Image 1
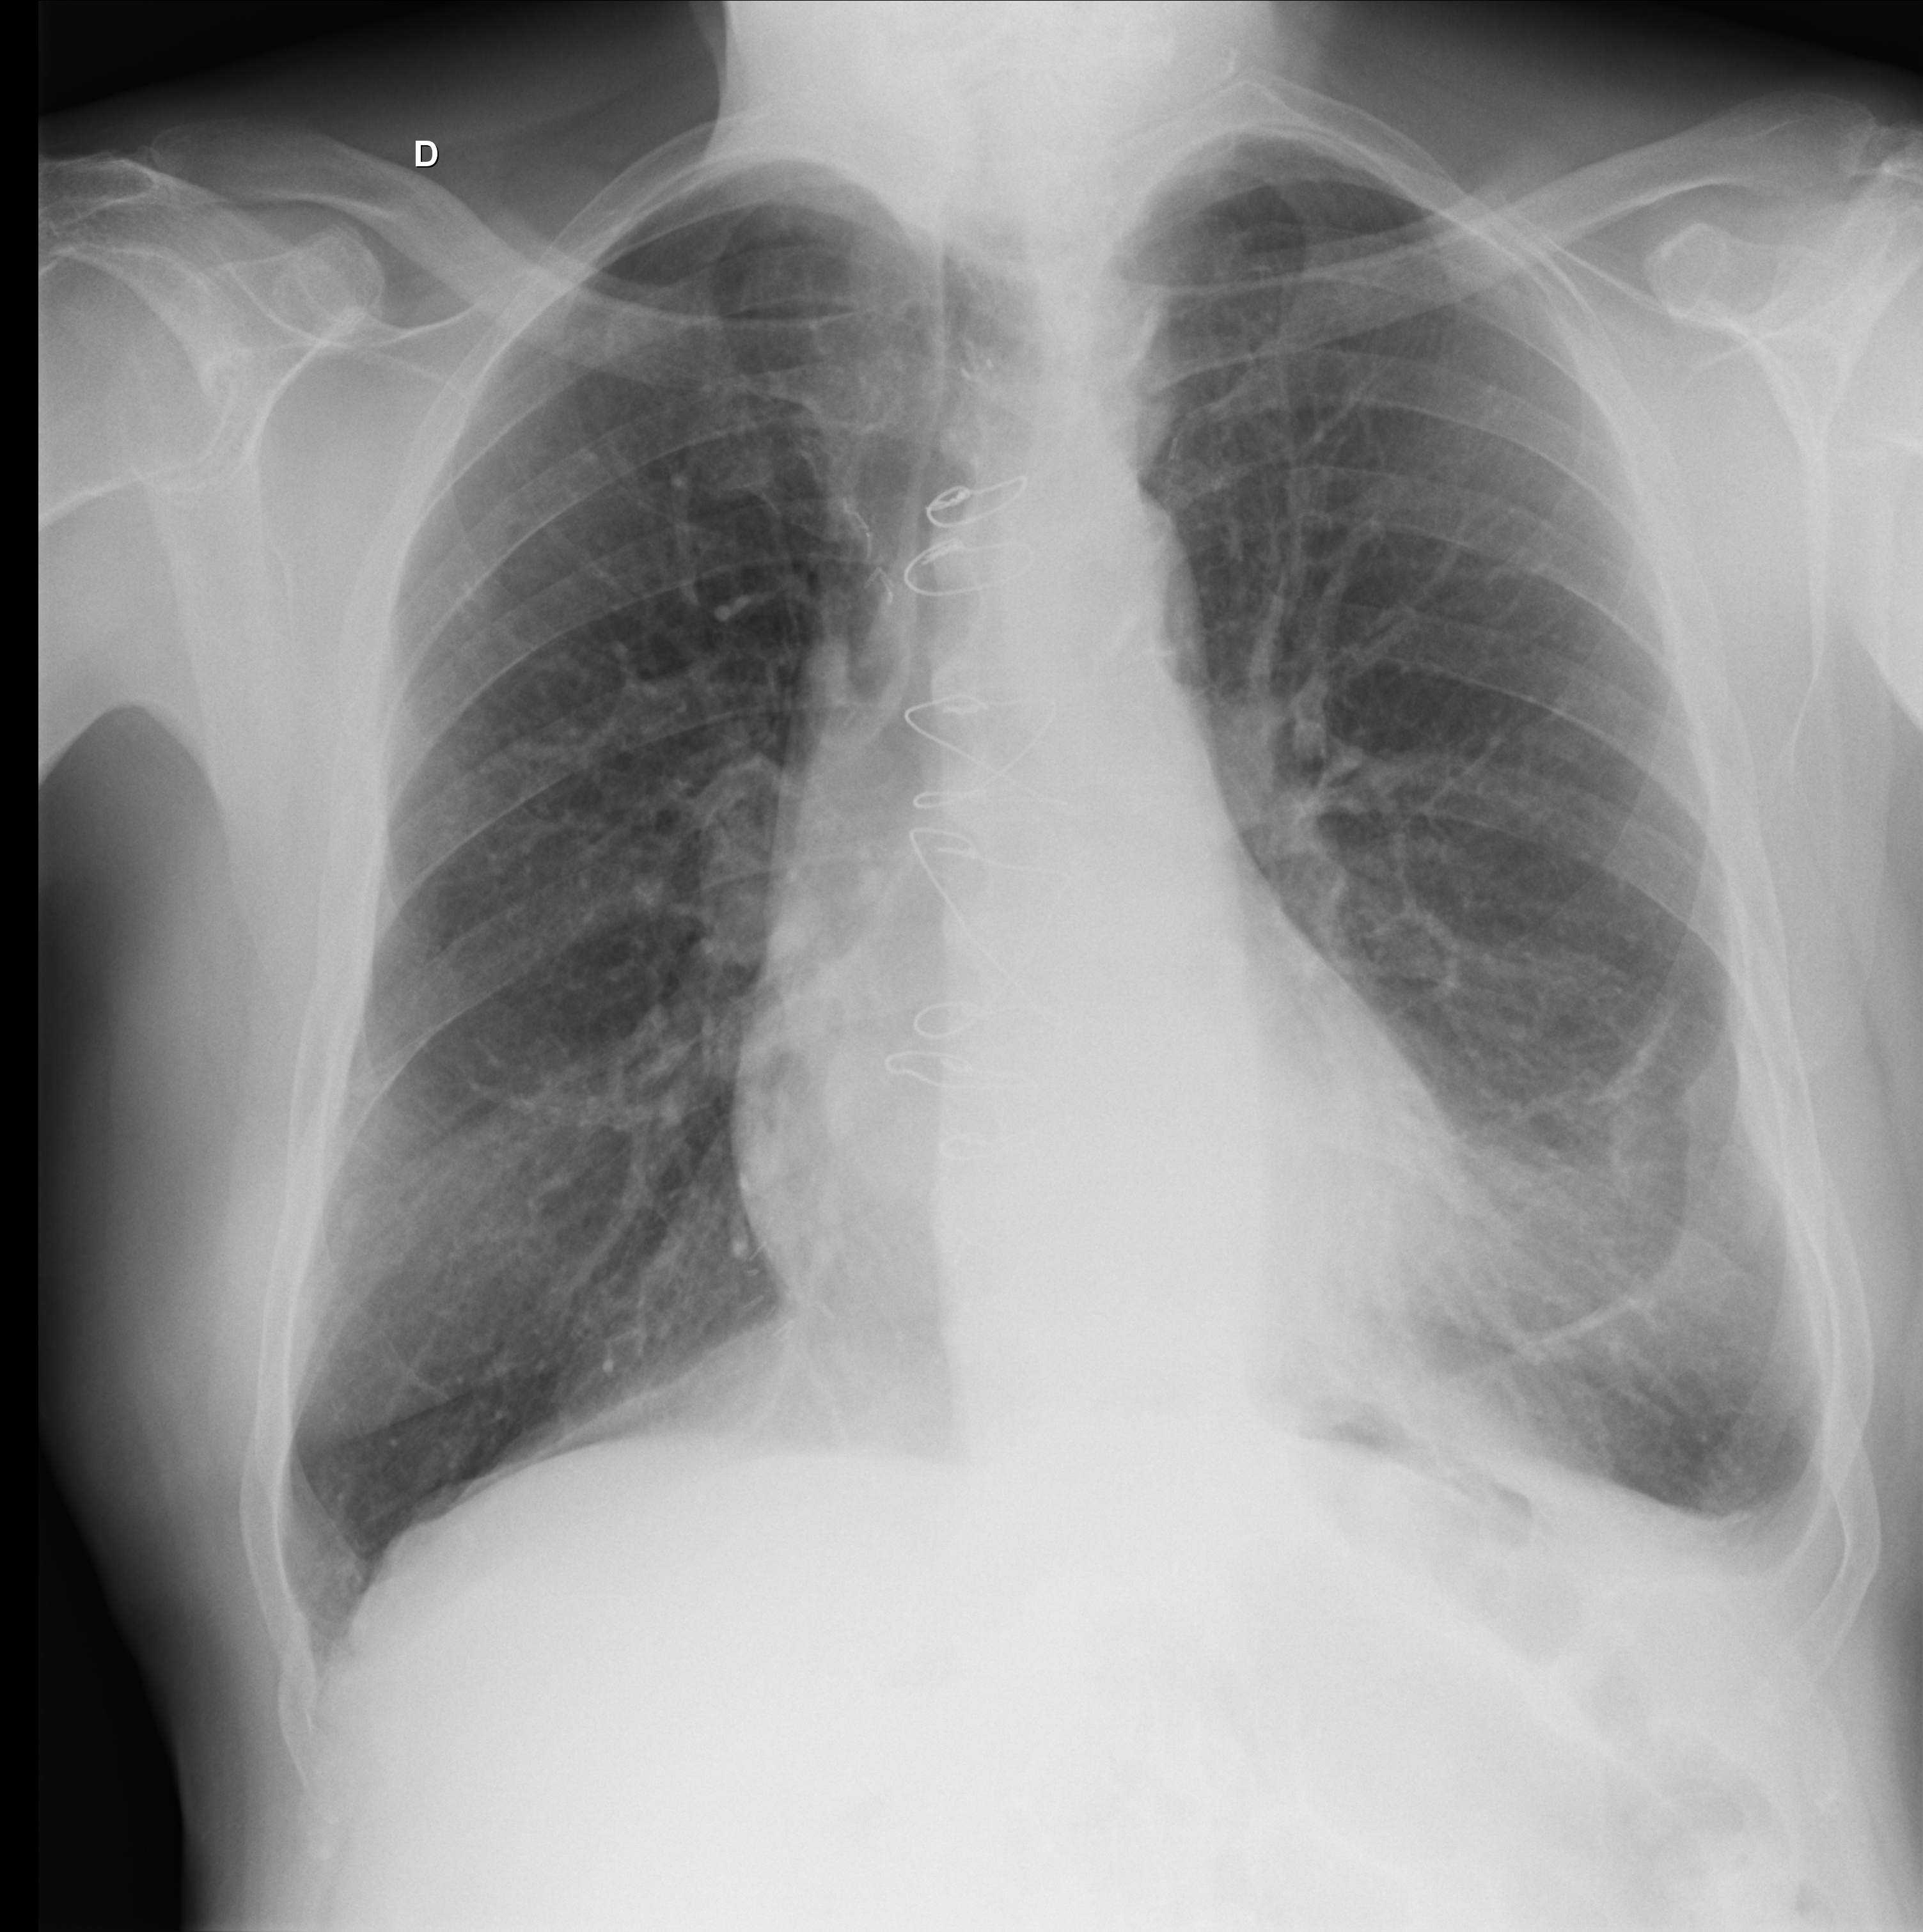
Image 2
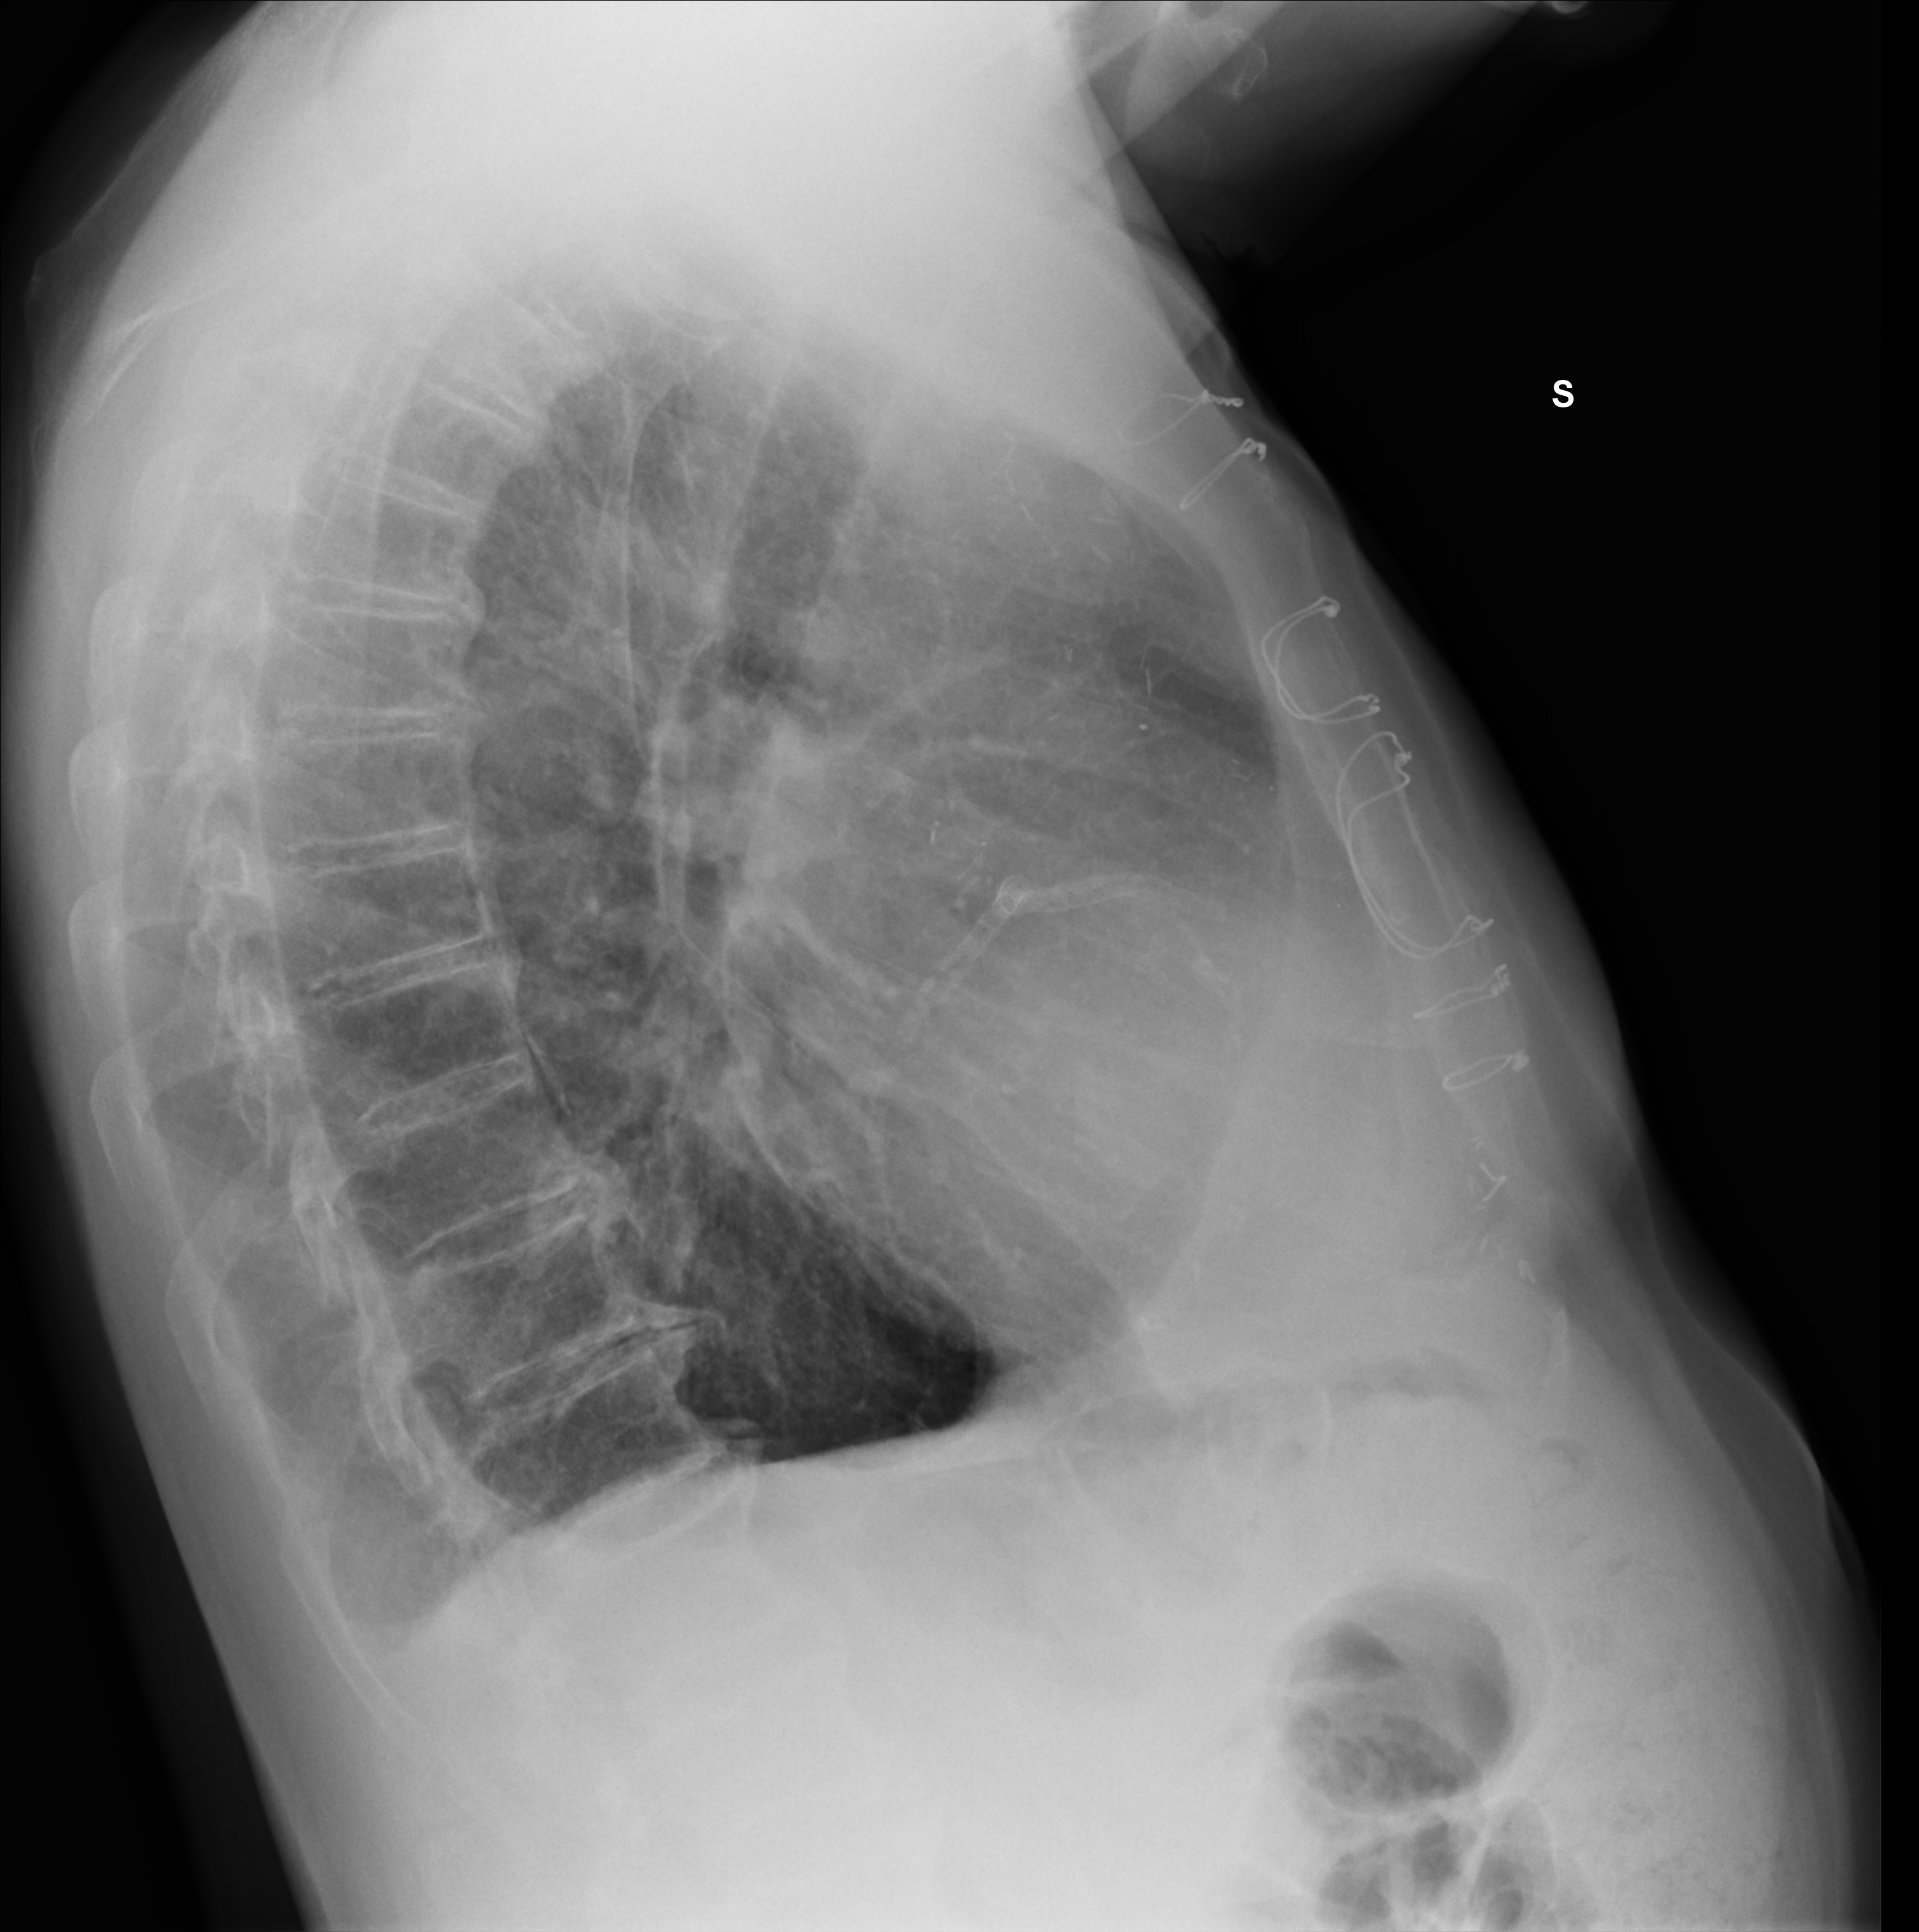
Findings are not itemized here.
Chest X-ray, two images: PA (Image 1), lateral (Image 2).
The nasopharyngeal swab was negative for SARS-CoV-2.
At least one radiological finding was recorded.